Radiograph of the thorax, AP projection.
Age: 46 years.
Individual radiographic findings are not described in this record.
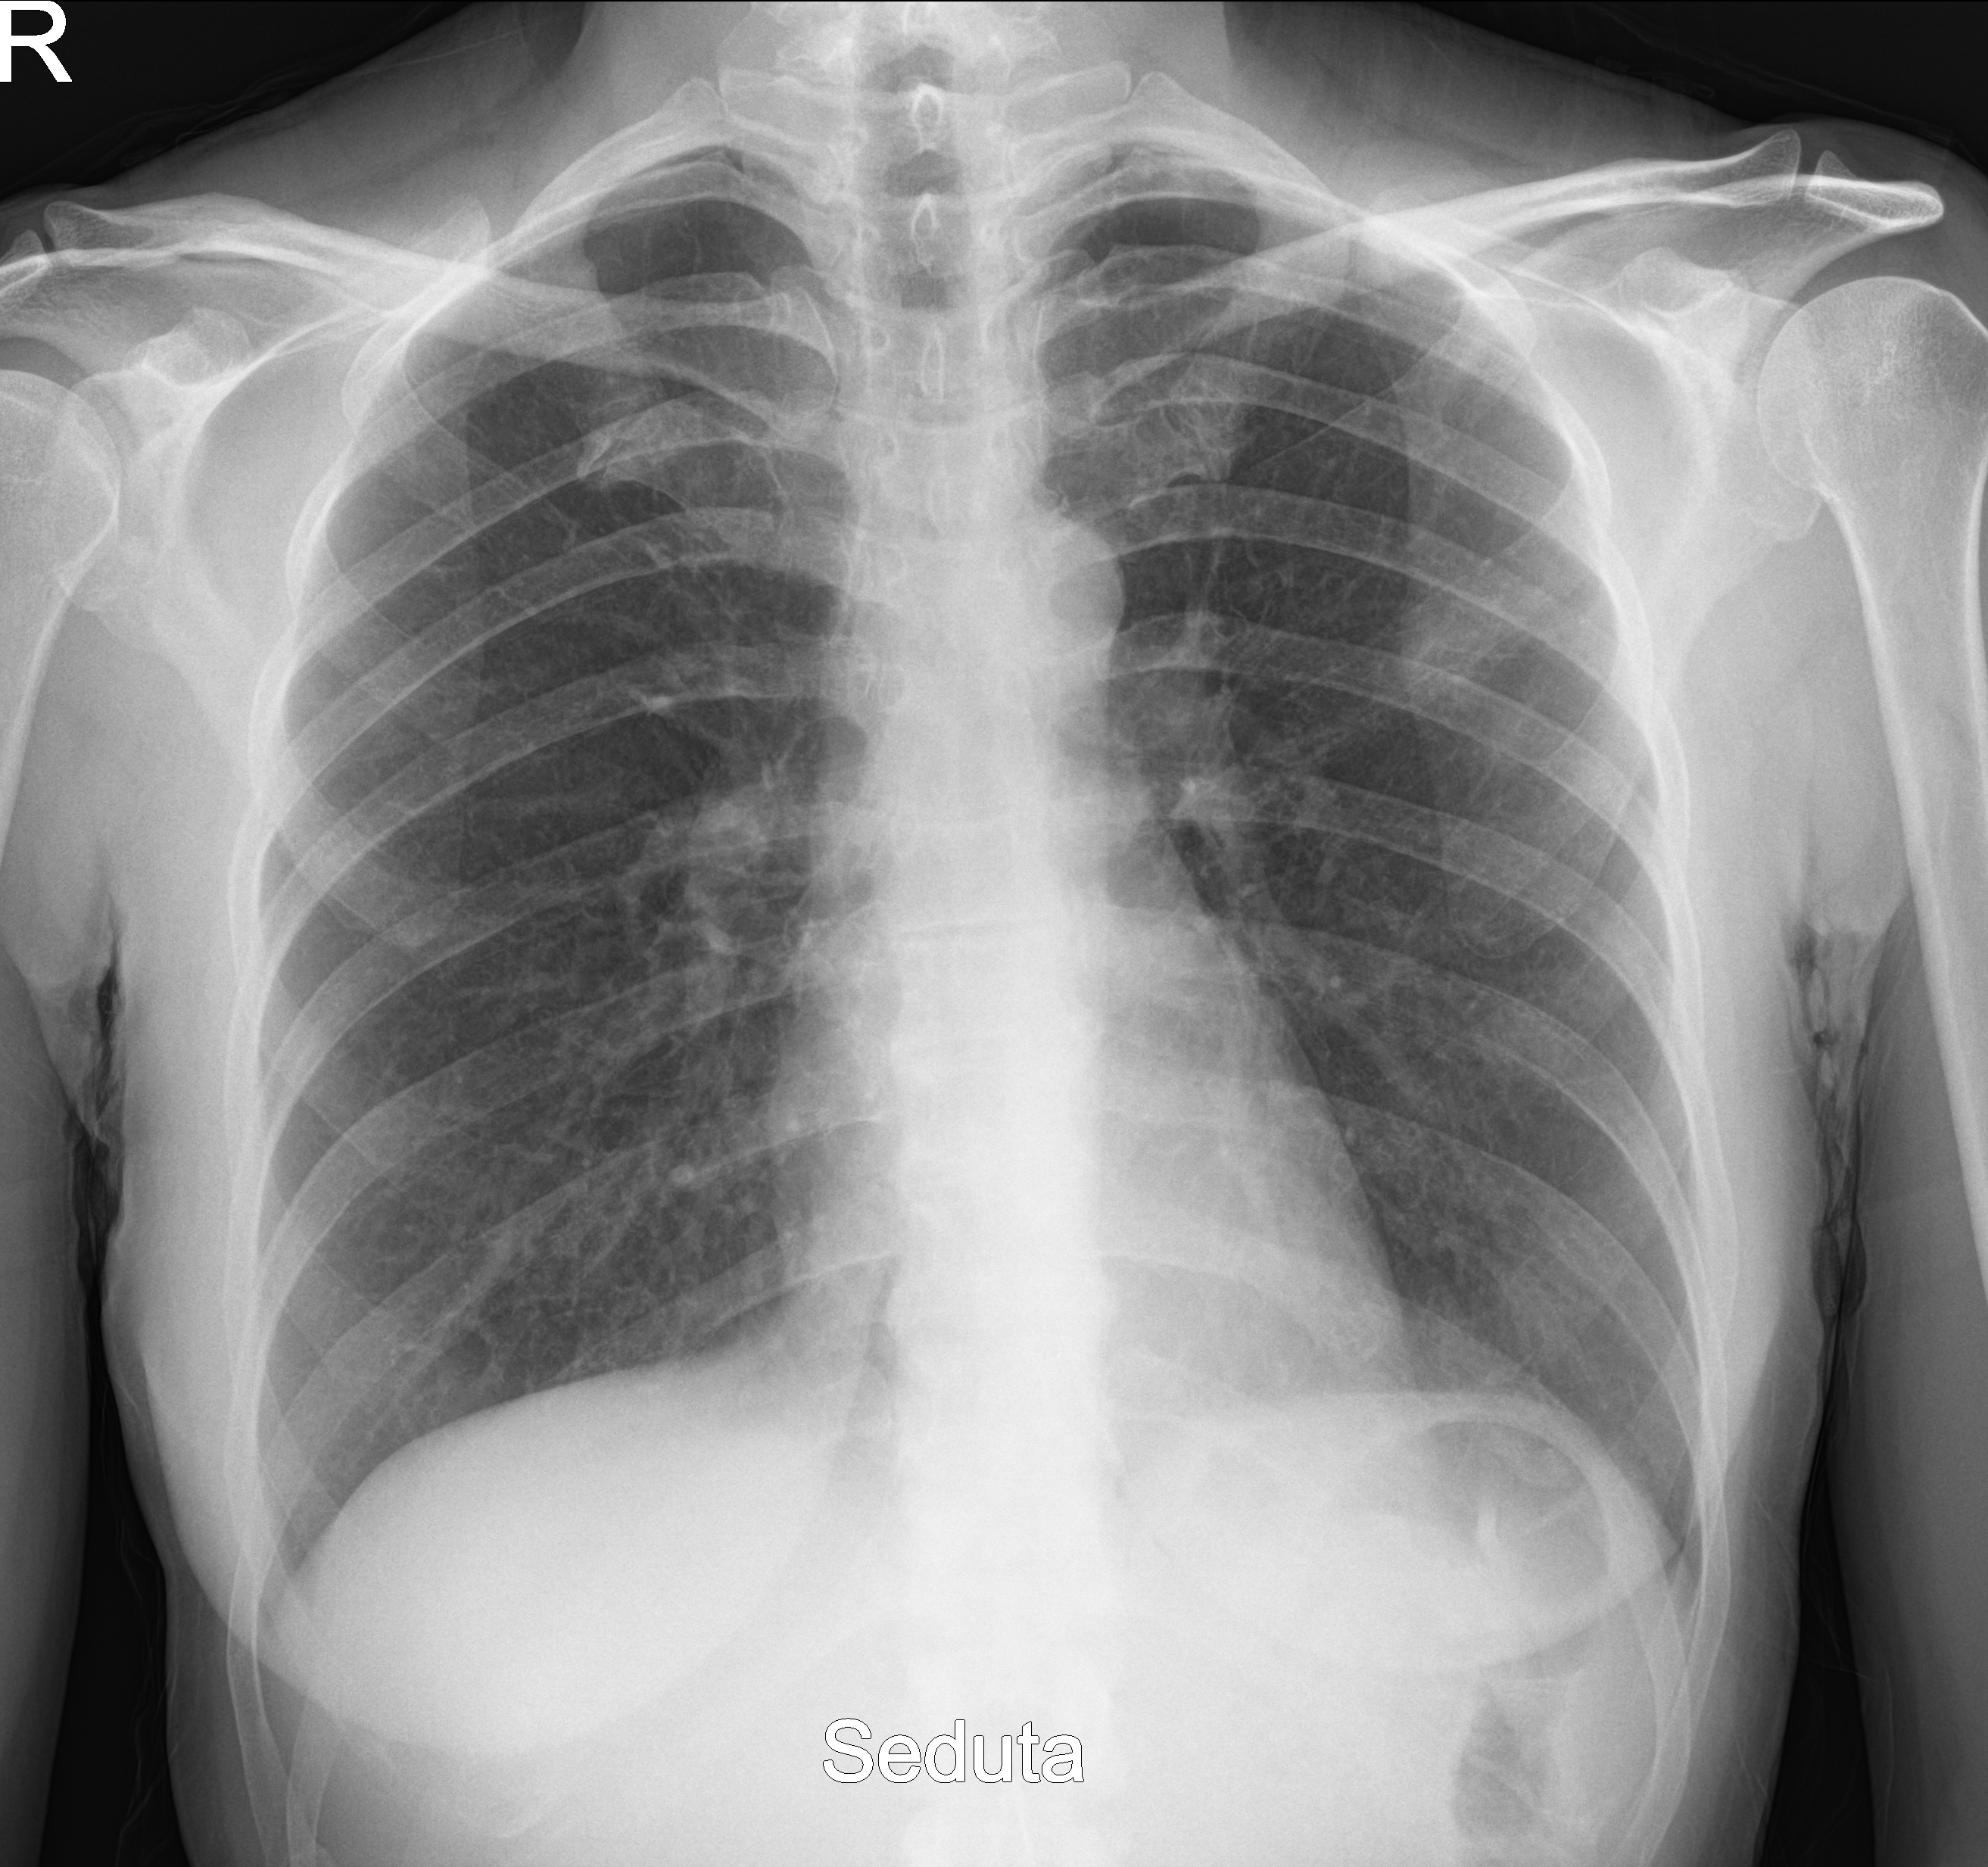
Patient sex: female
SARS-CoV-2 swab result: positive (virus detected)